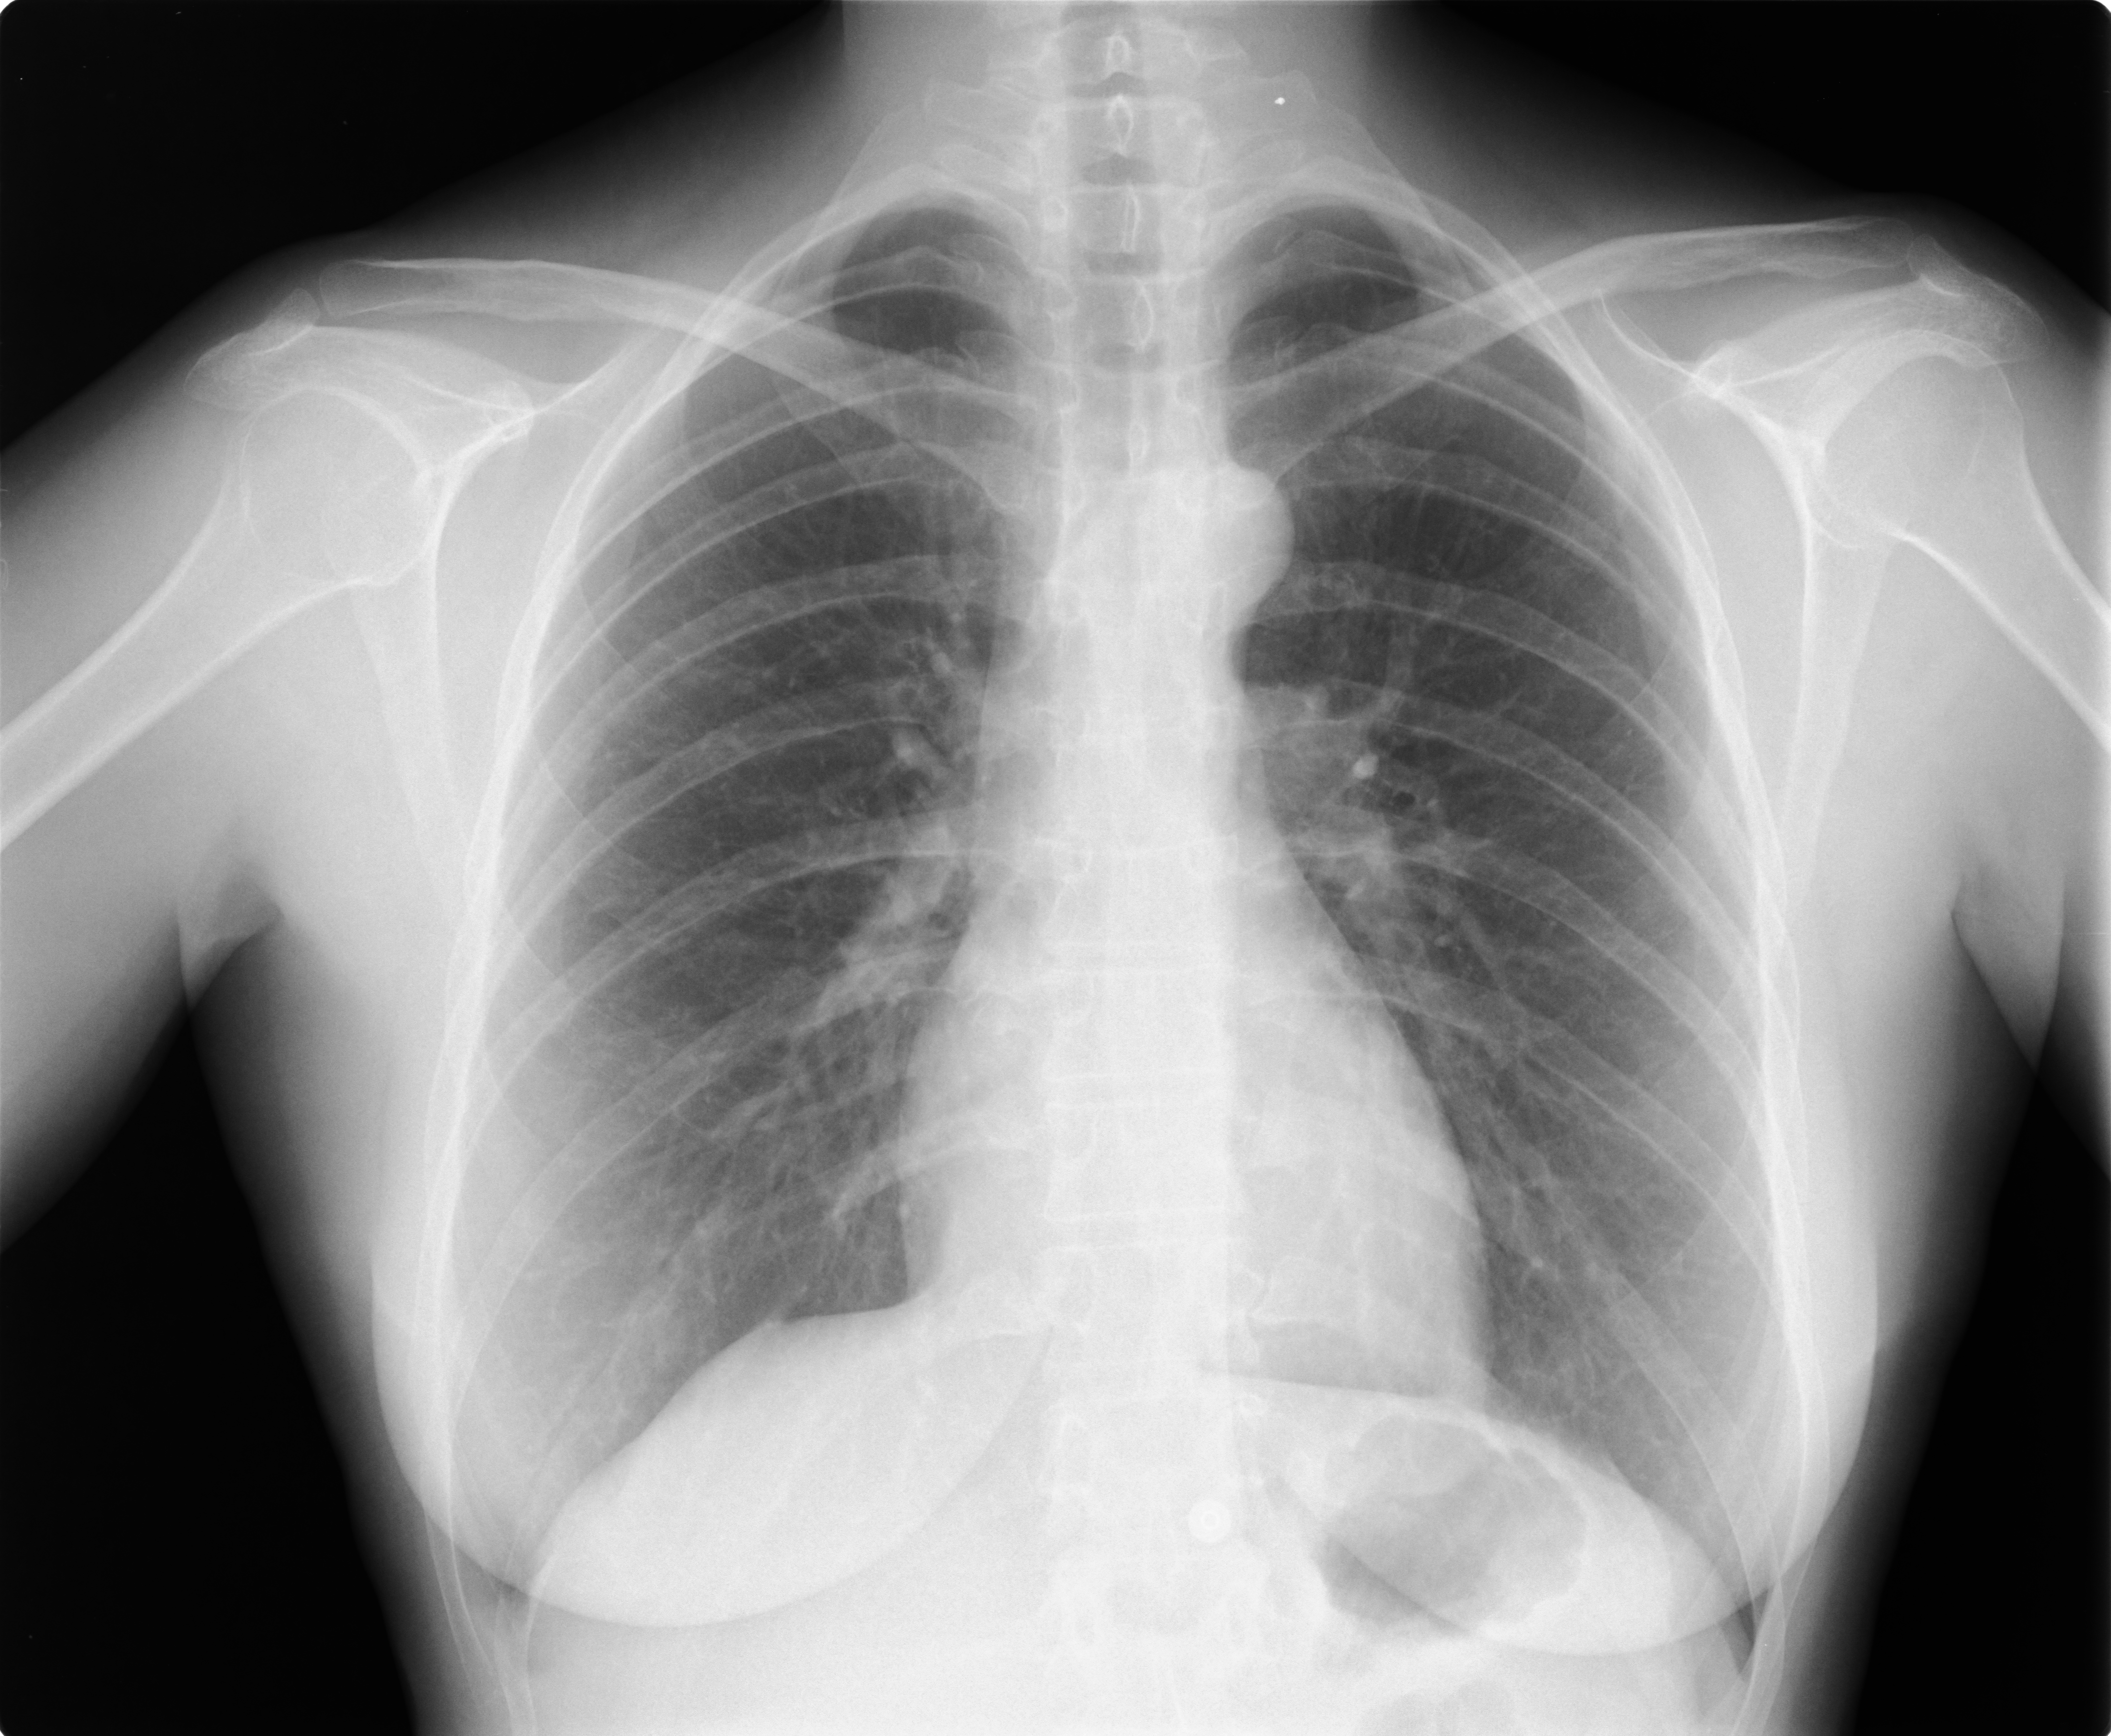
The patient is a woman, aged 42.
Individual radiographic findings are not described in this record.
Chest radiograph.
SARS-CoV-2 swab:
Negative (virus not detected).
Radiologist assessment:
No apparent lung abnormality.